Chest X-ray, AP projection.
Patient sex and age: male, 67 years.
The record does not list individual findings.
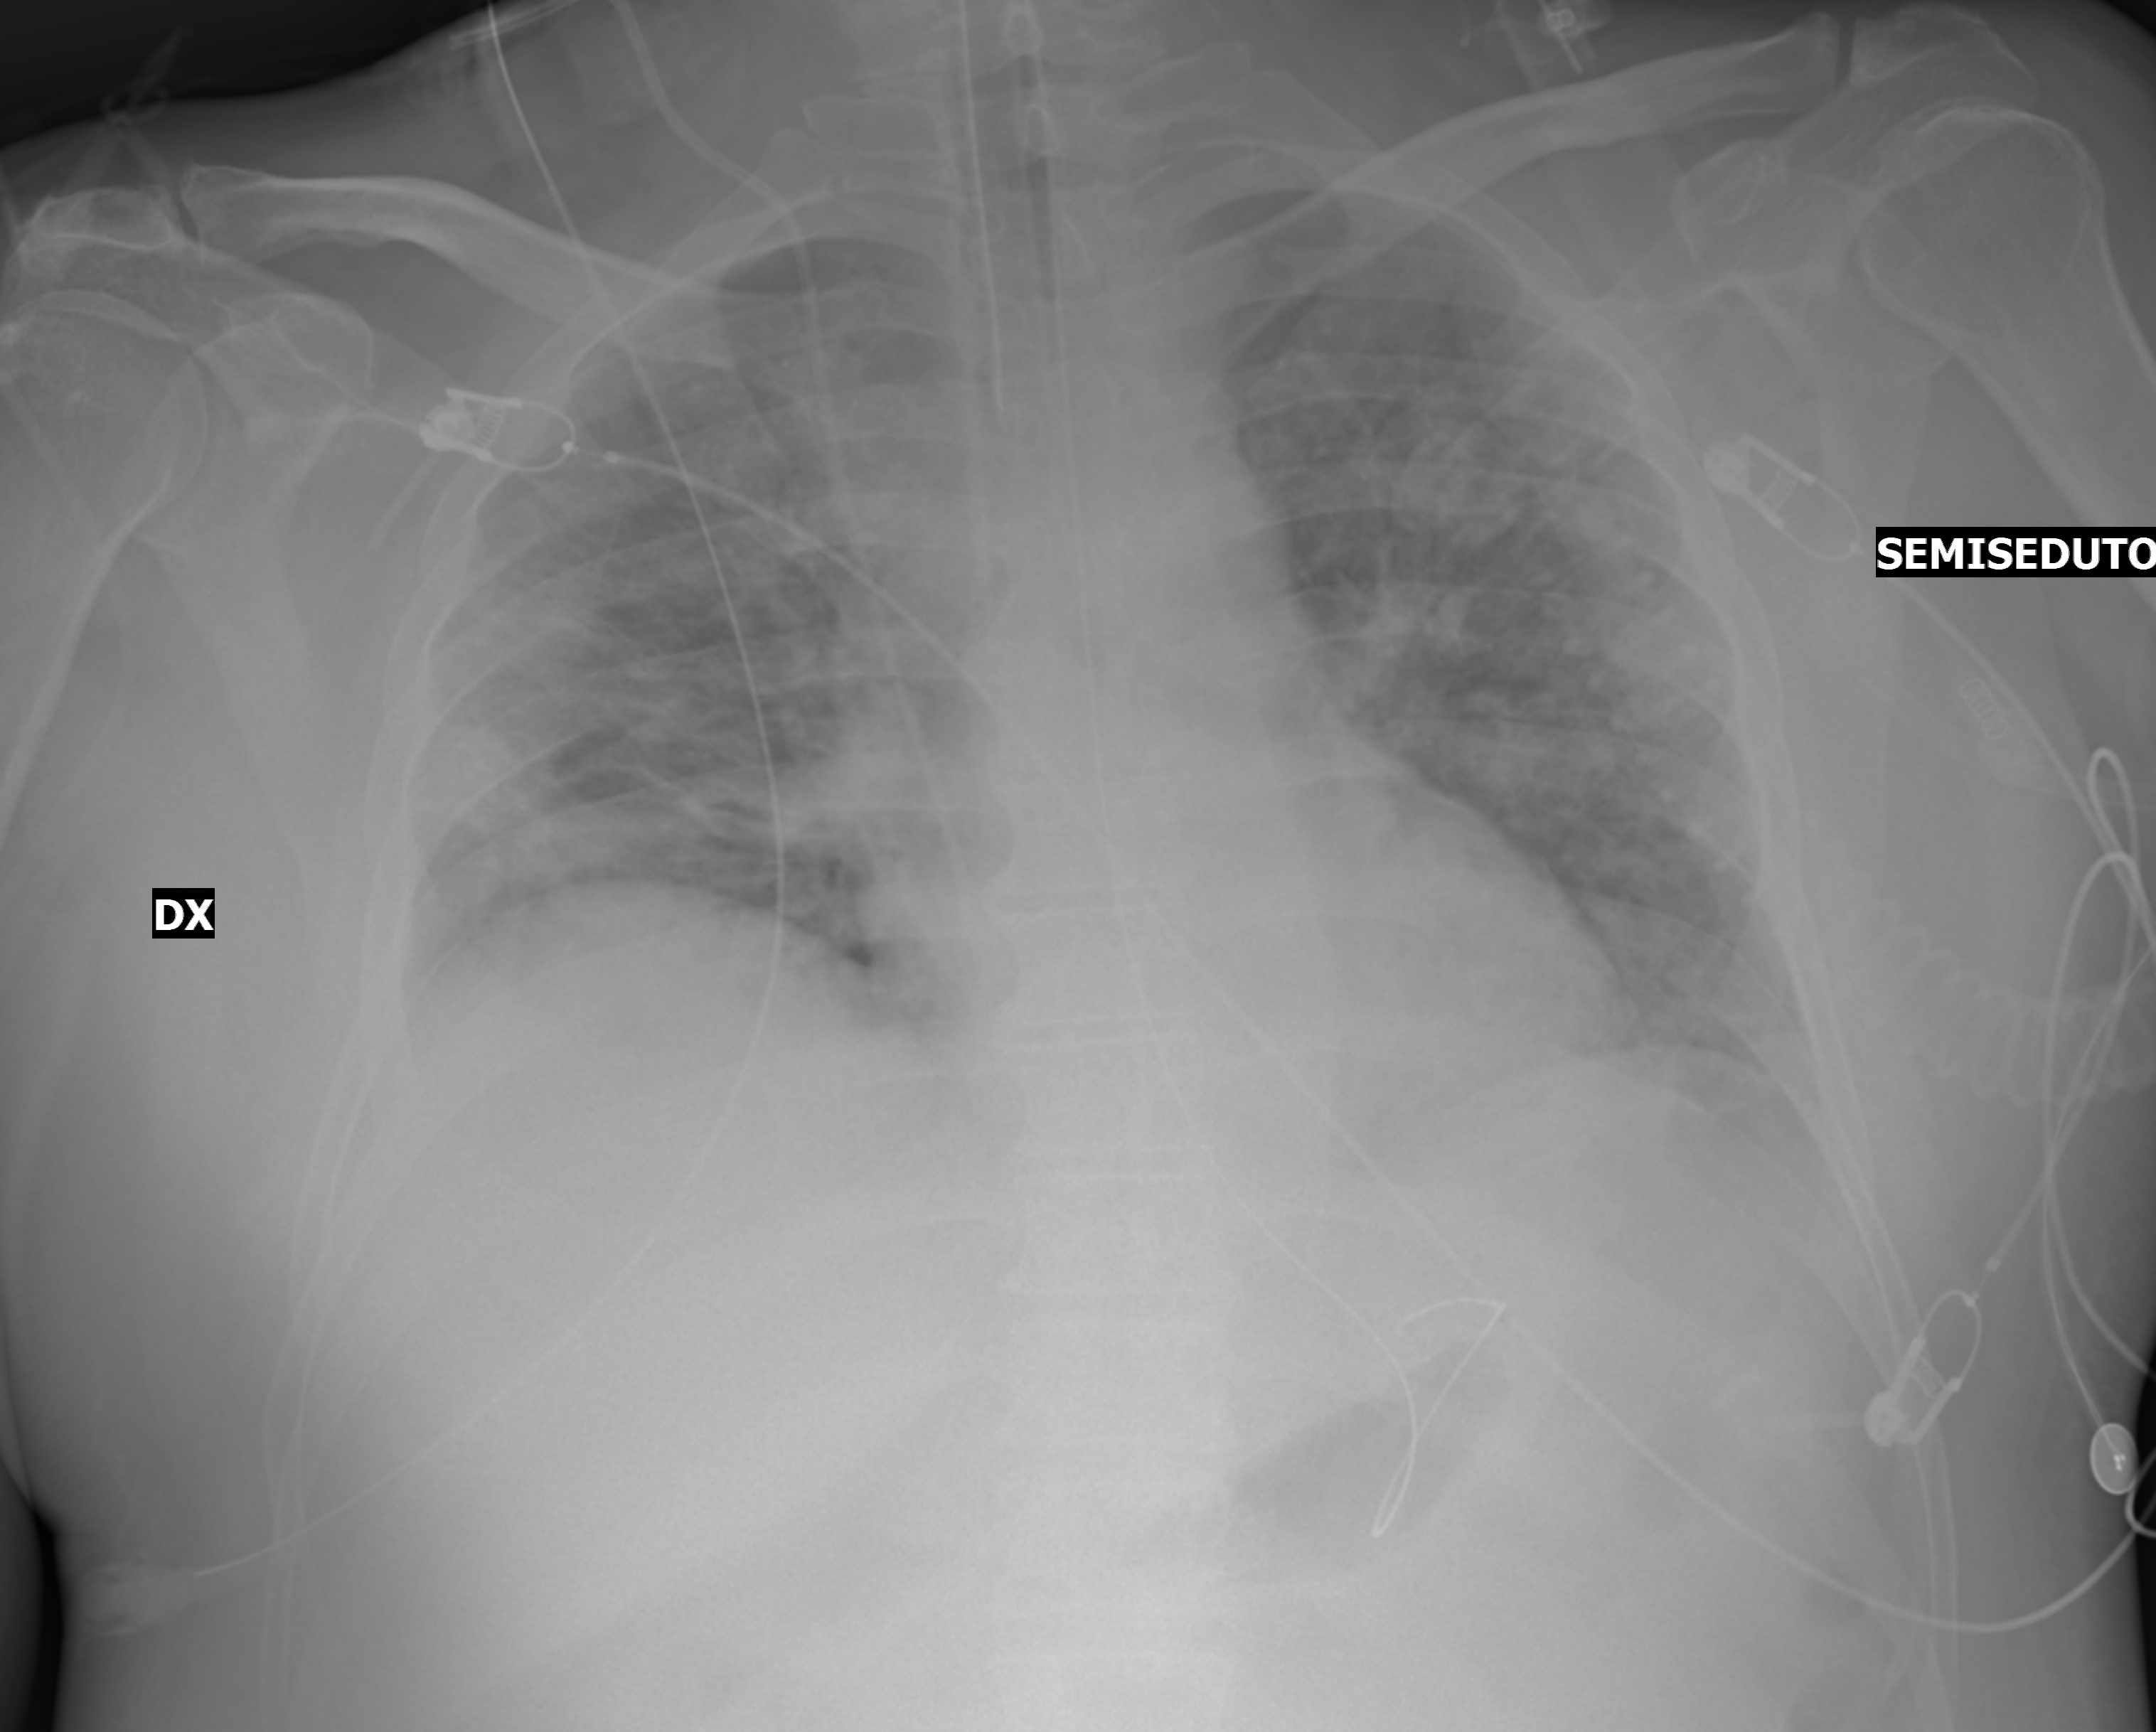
The patient tested positive for COVID-19 on a nasopharyngeal swab.